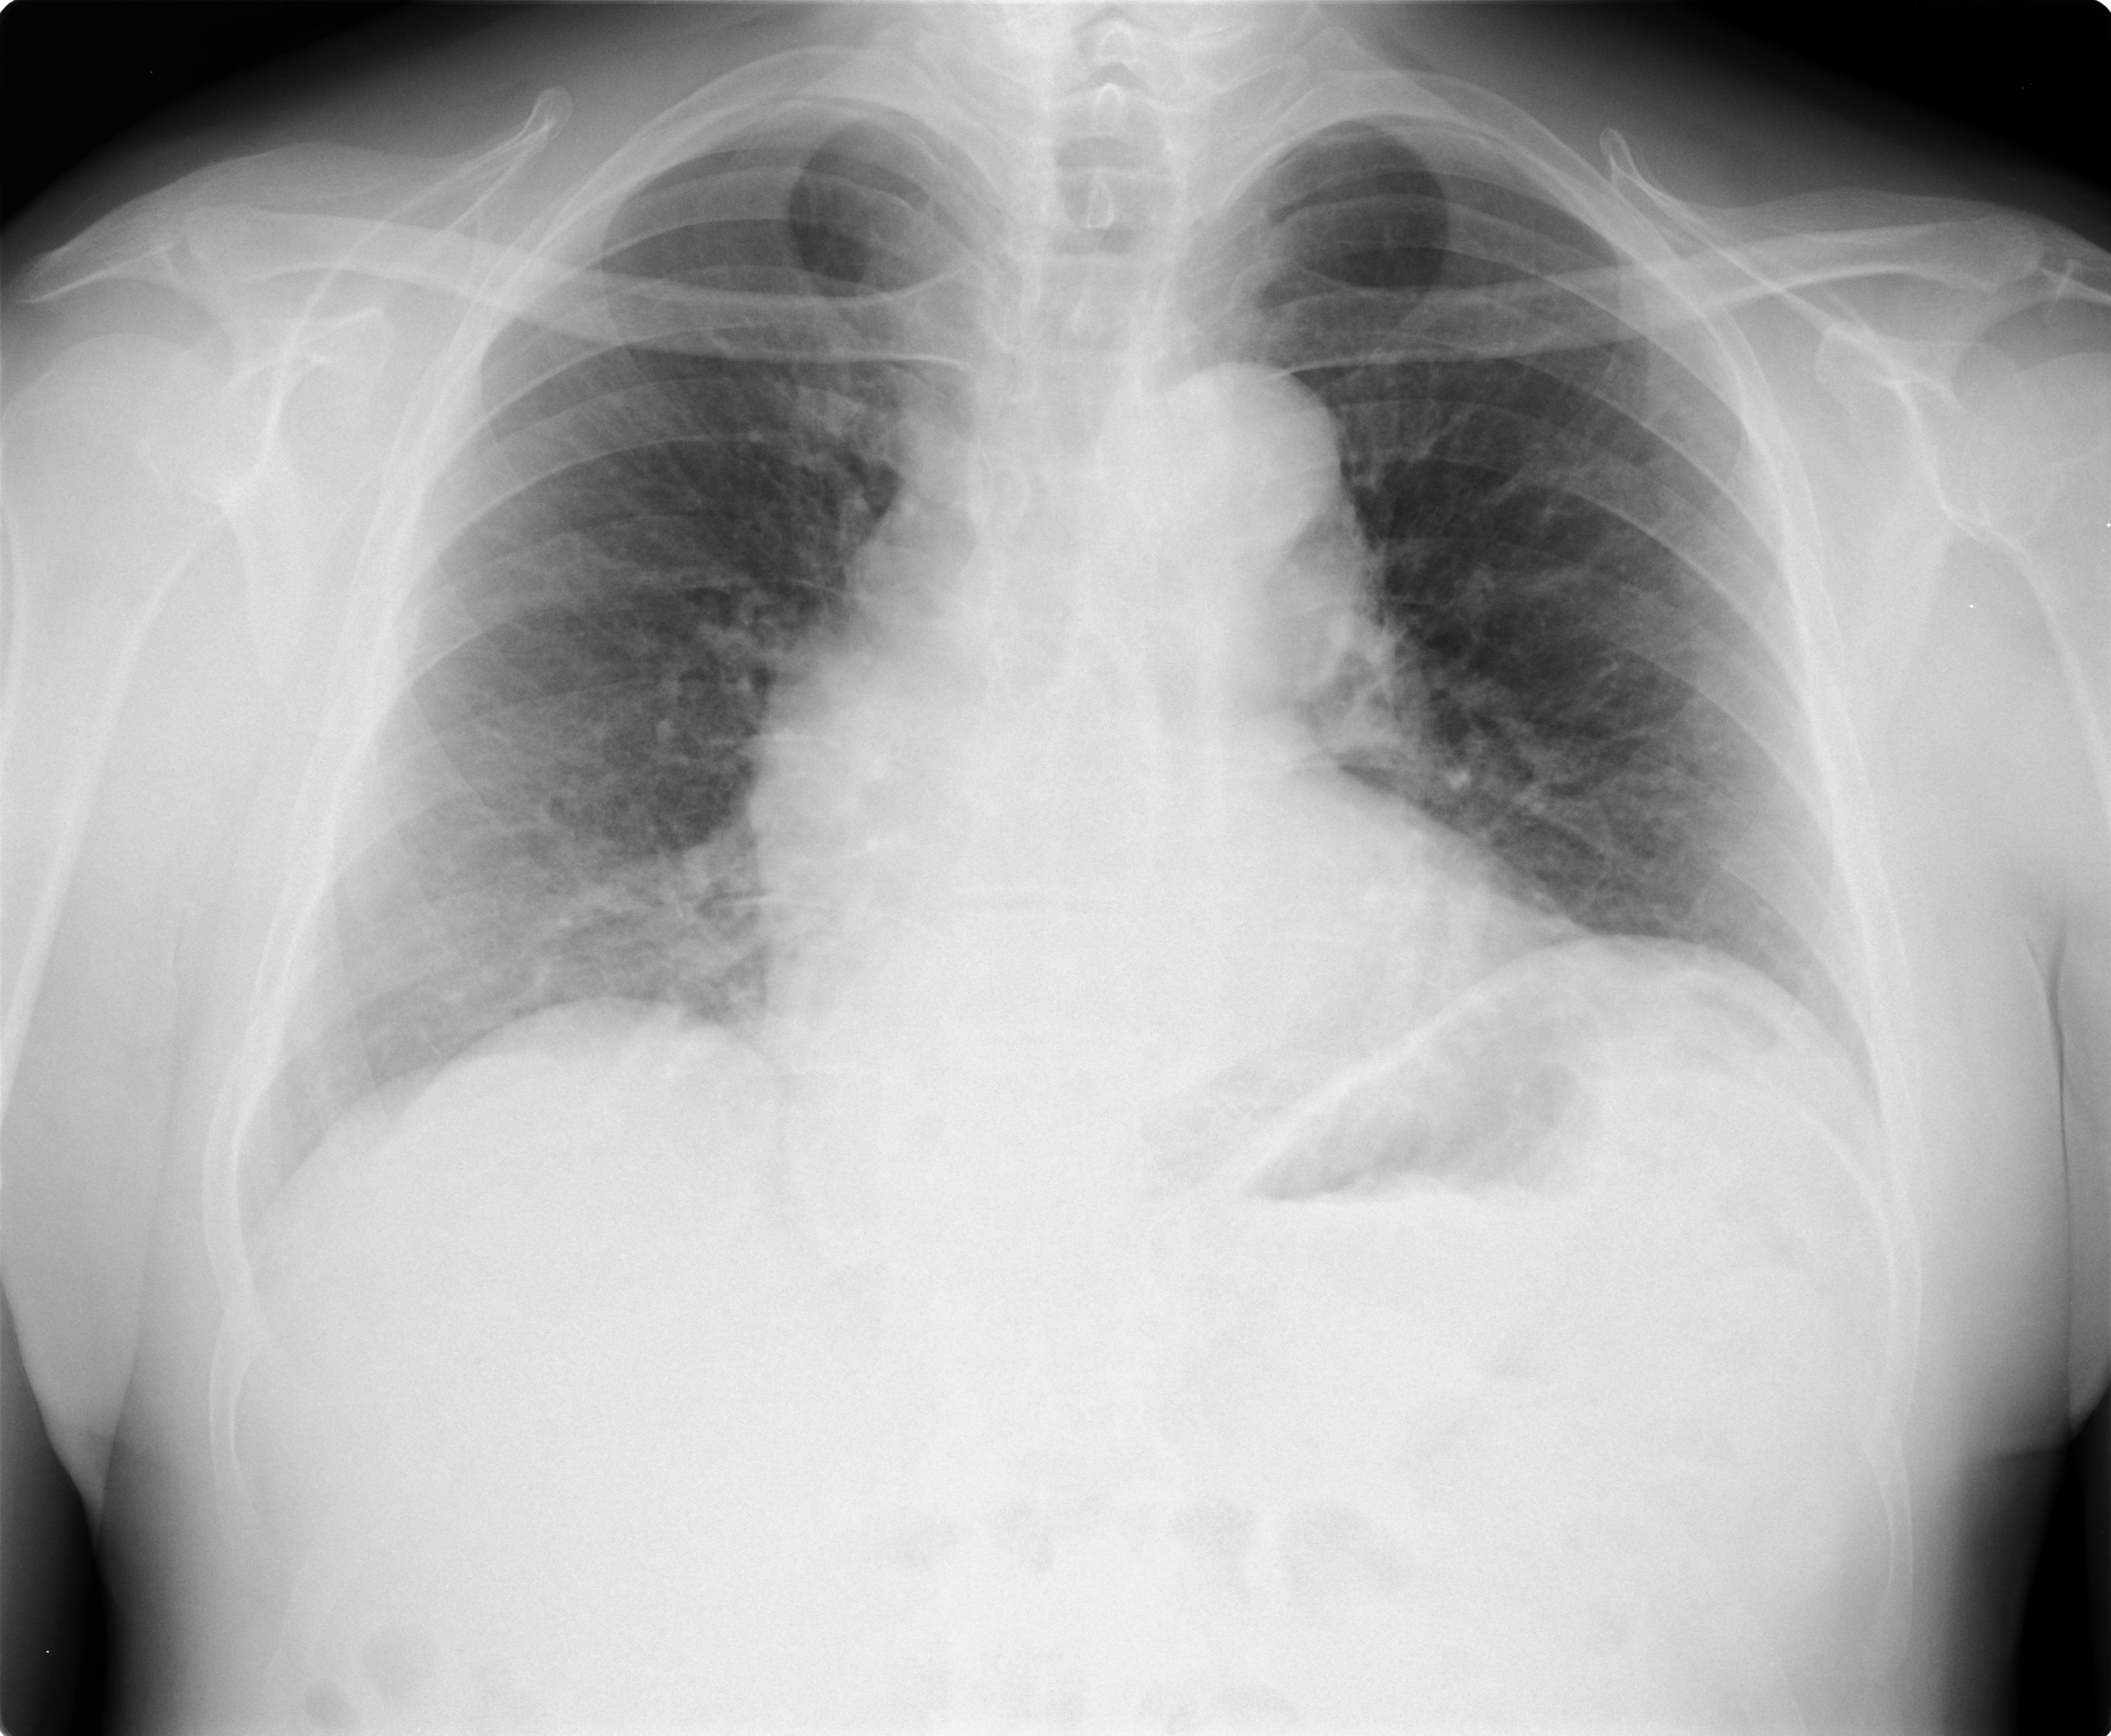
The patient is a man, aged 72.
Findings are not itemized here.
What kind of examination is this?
Chest radiograph.
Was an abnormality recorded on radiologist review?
No. On radiologist review, no apparent lung pathology was seen.
A nasopharyngeal swab confirmed SARS-CoV-2 infection in this patient.